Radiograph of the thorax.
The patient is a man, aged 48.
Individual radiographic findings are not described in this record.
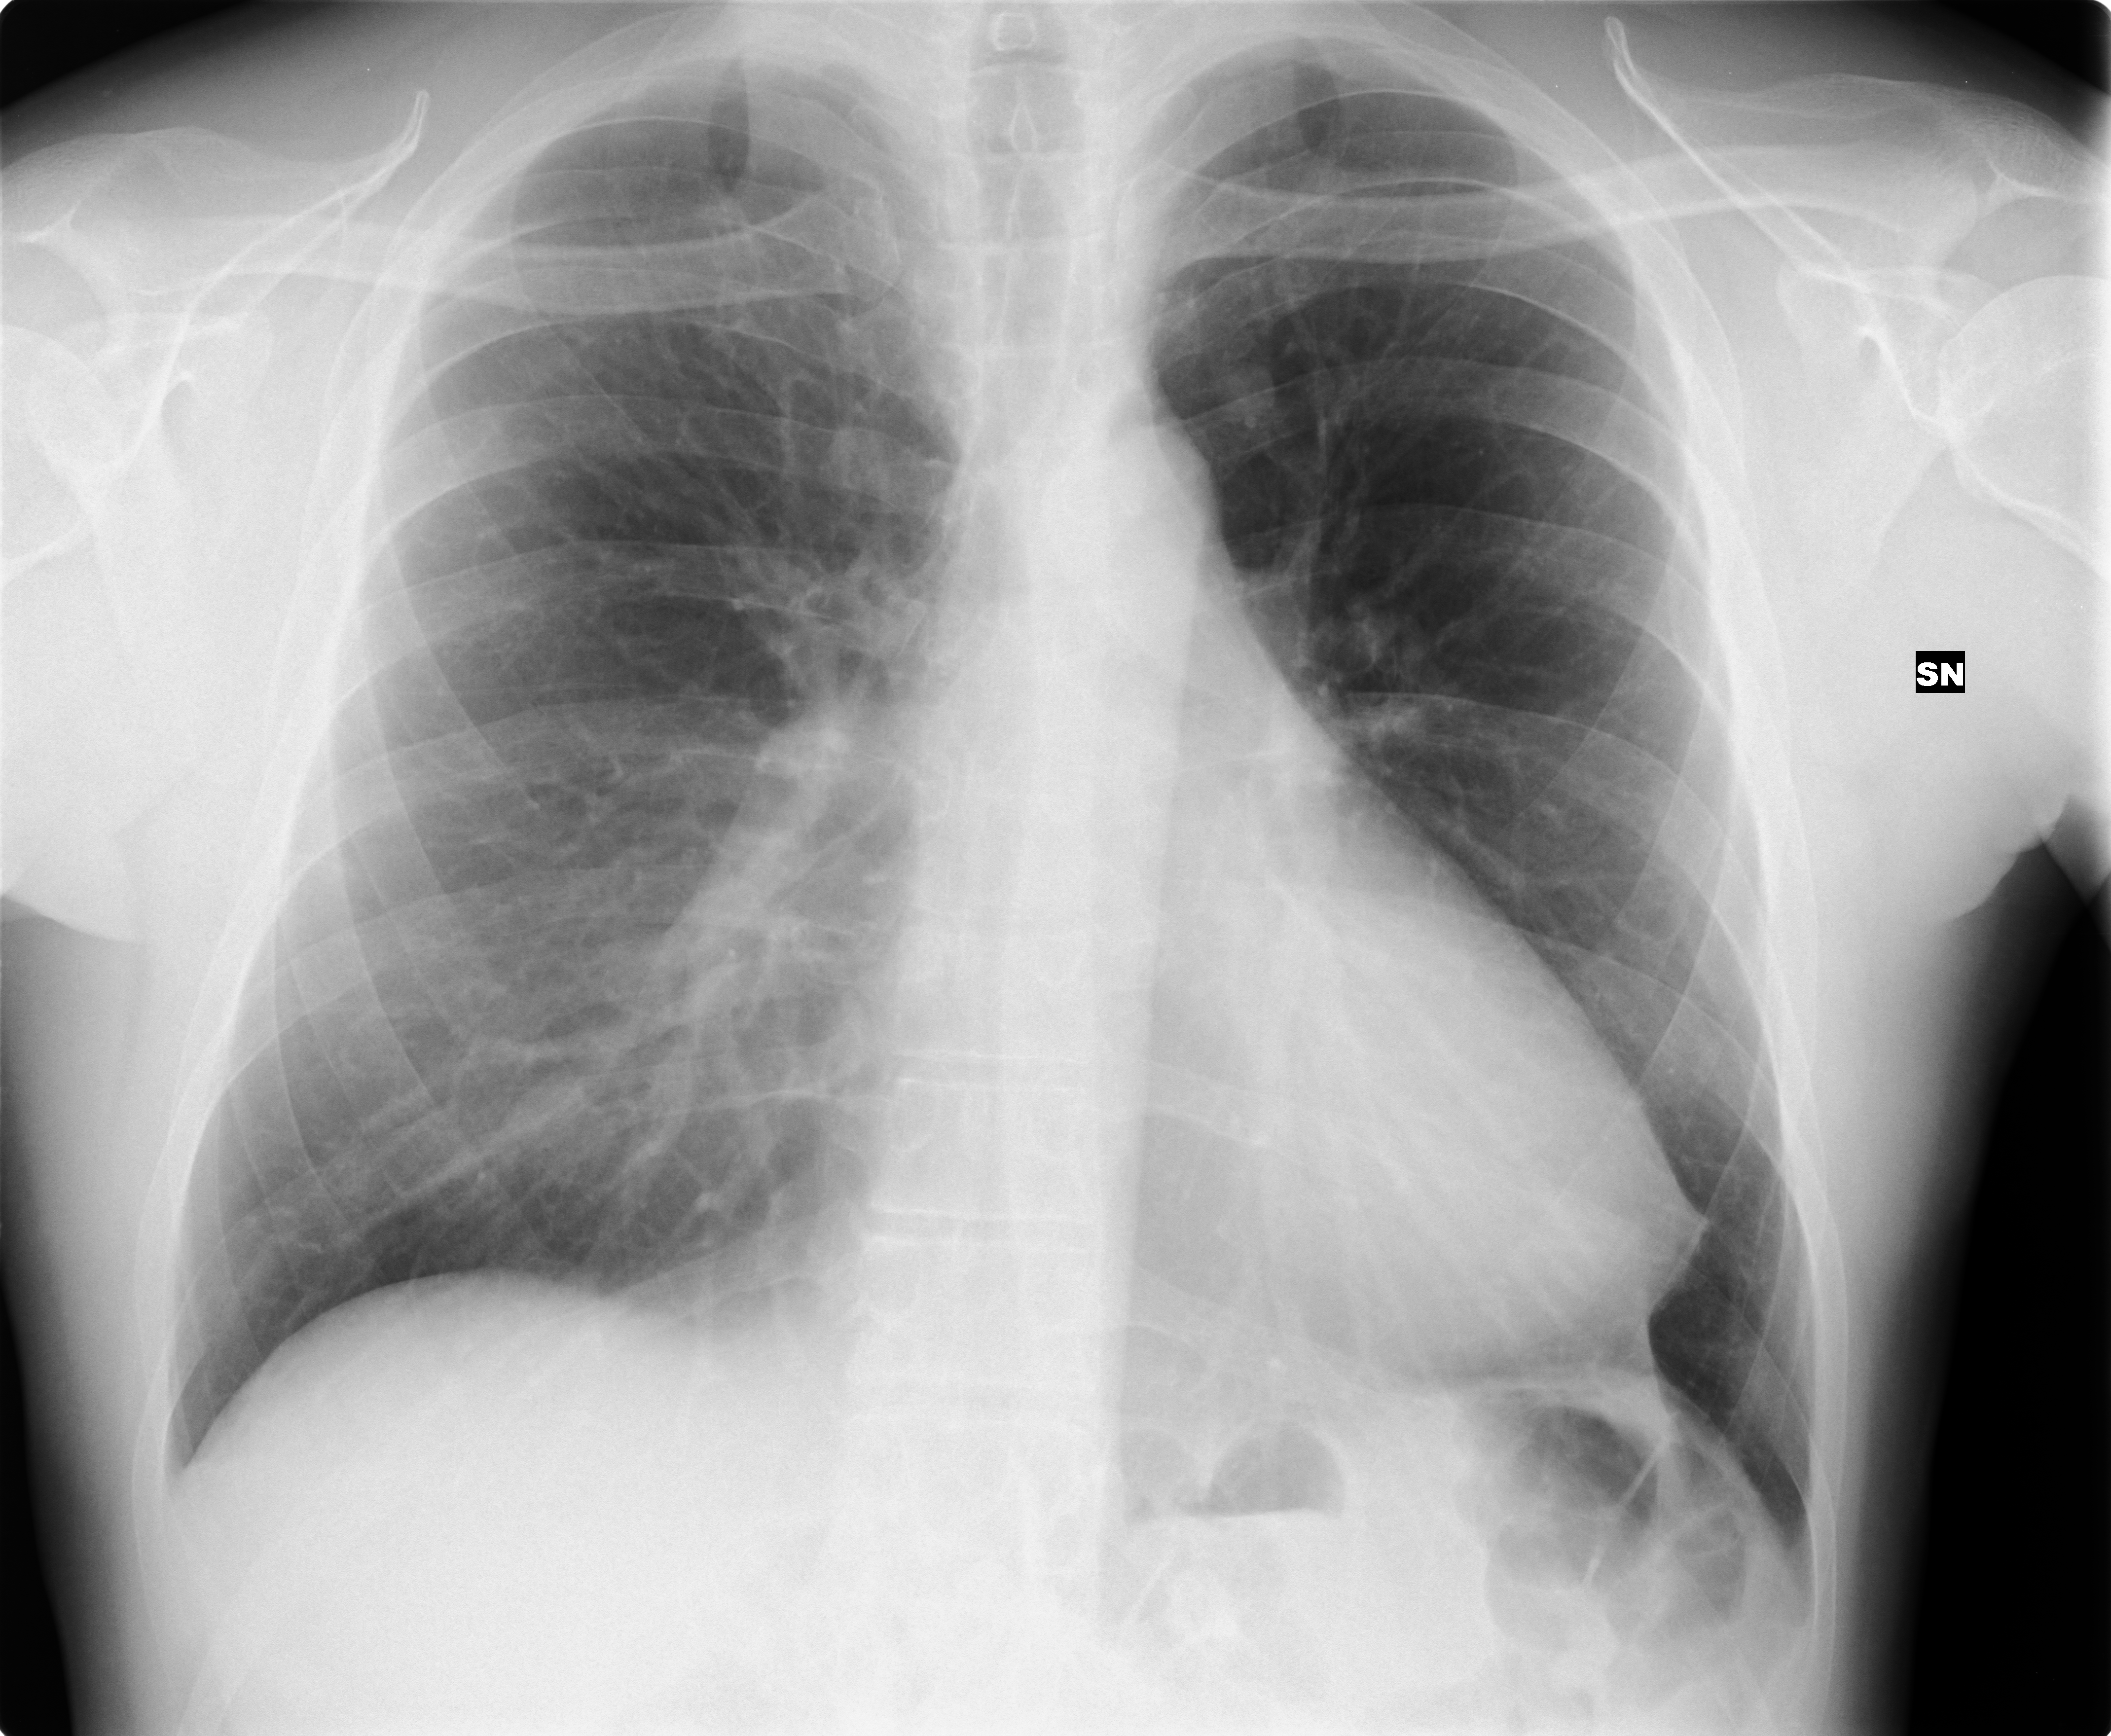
Radiologists recorded an abnormal finding.
Laboratory testing of a nasopharyngeal swab was positive for SARS-CoV-2.